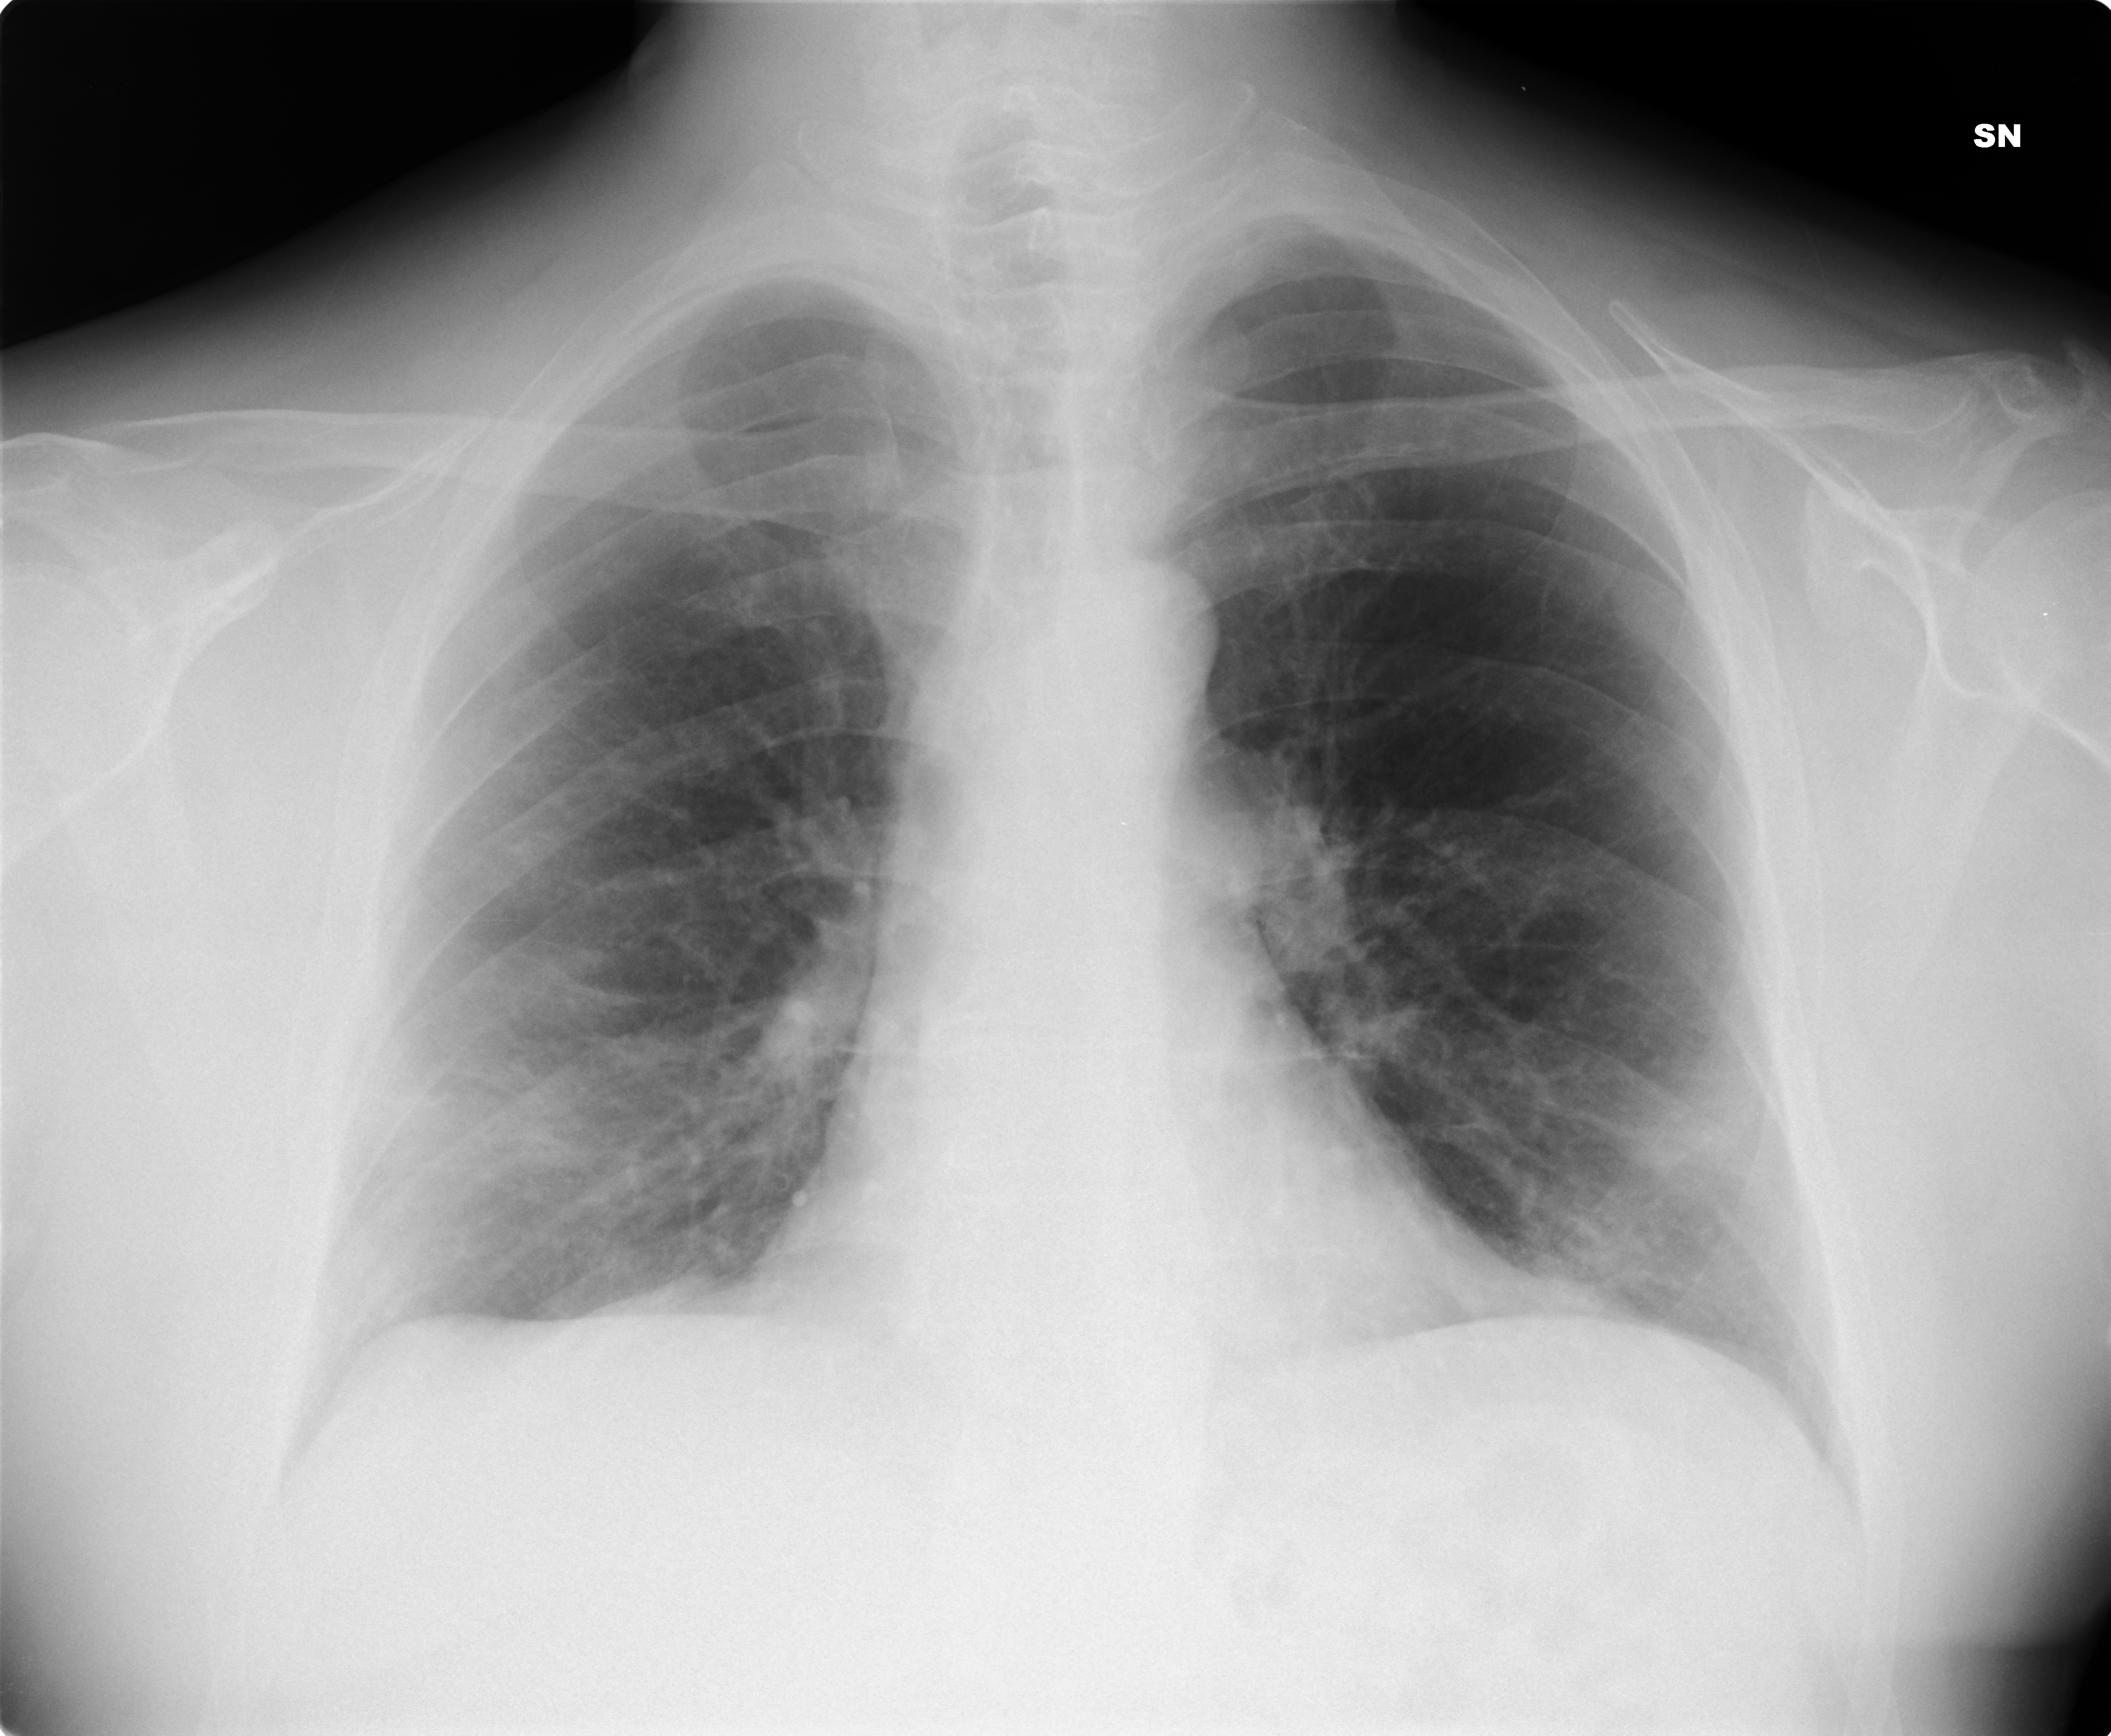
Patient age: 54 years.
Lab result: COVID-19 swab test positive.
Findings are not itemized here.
{
  "exam": "CXR",
  "sex": "male",
  "radiologist_review": "no apparent lung pathology"
}